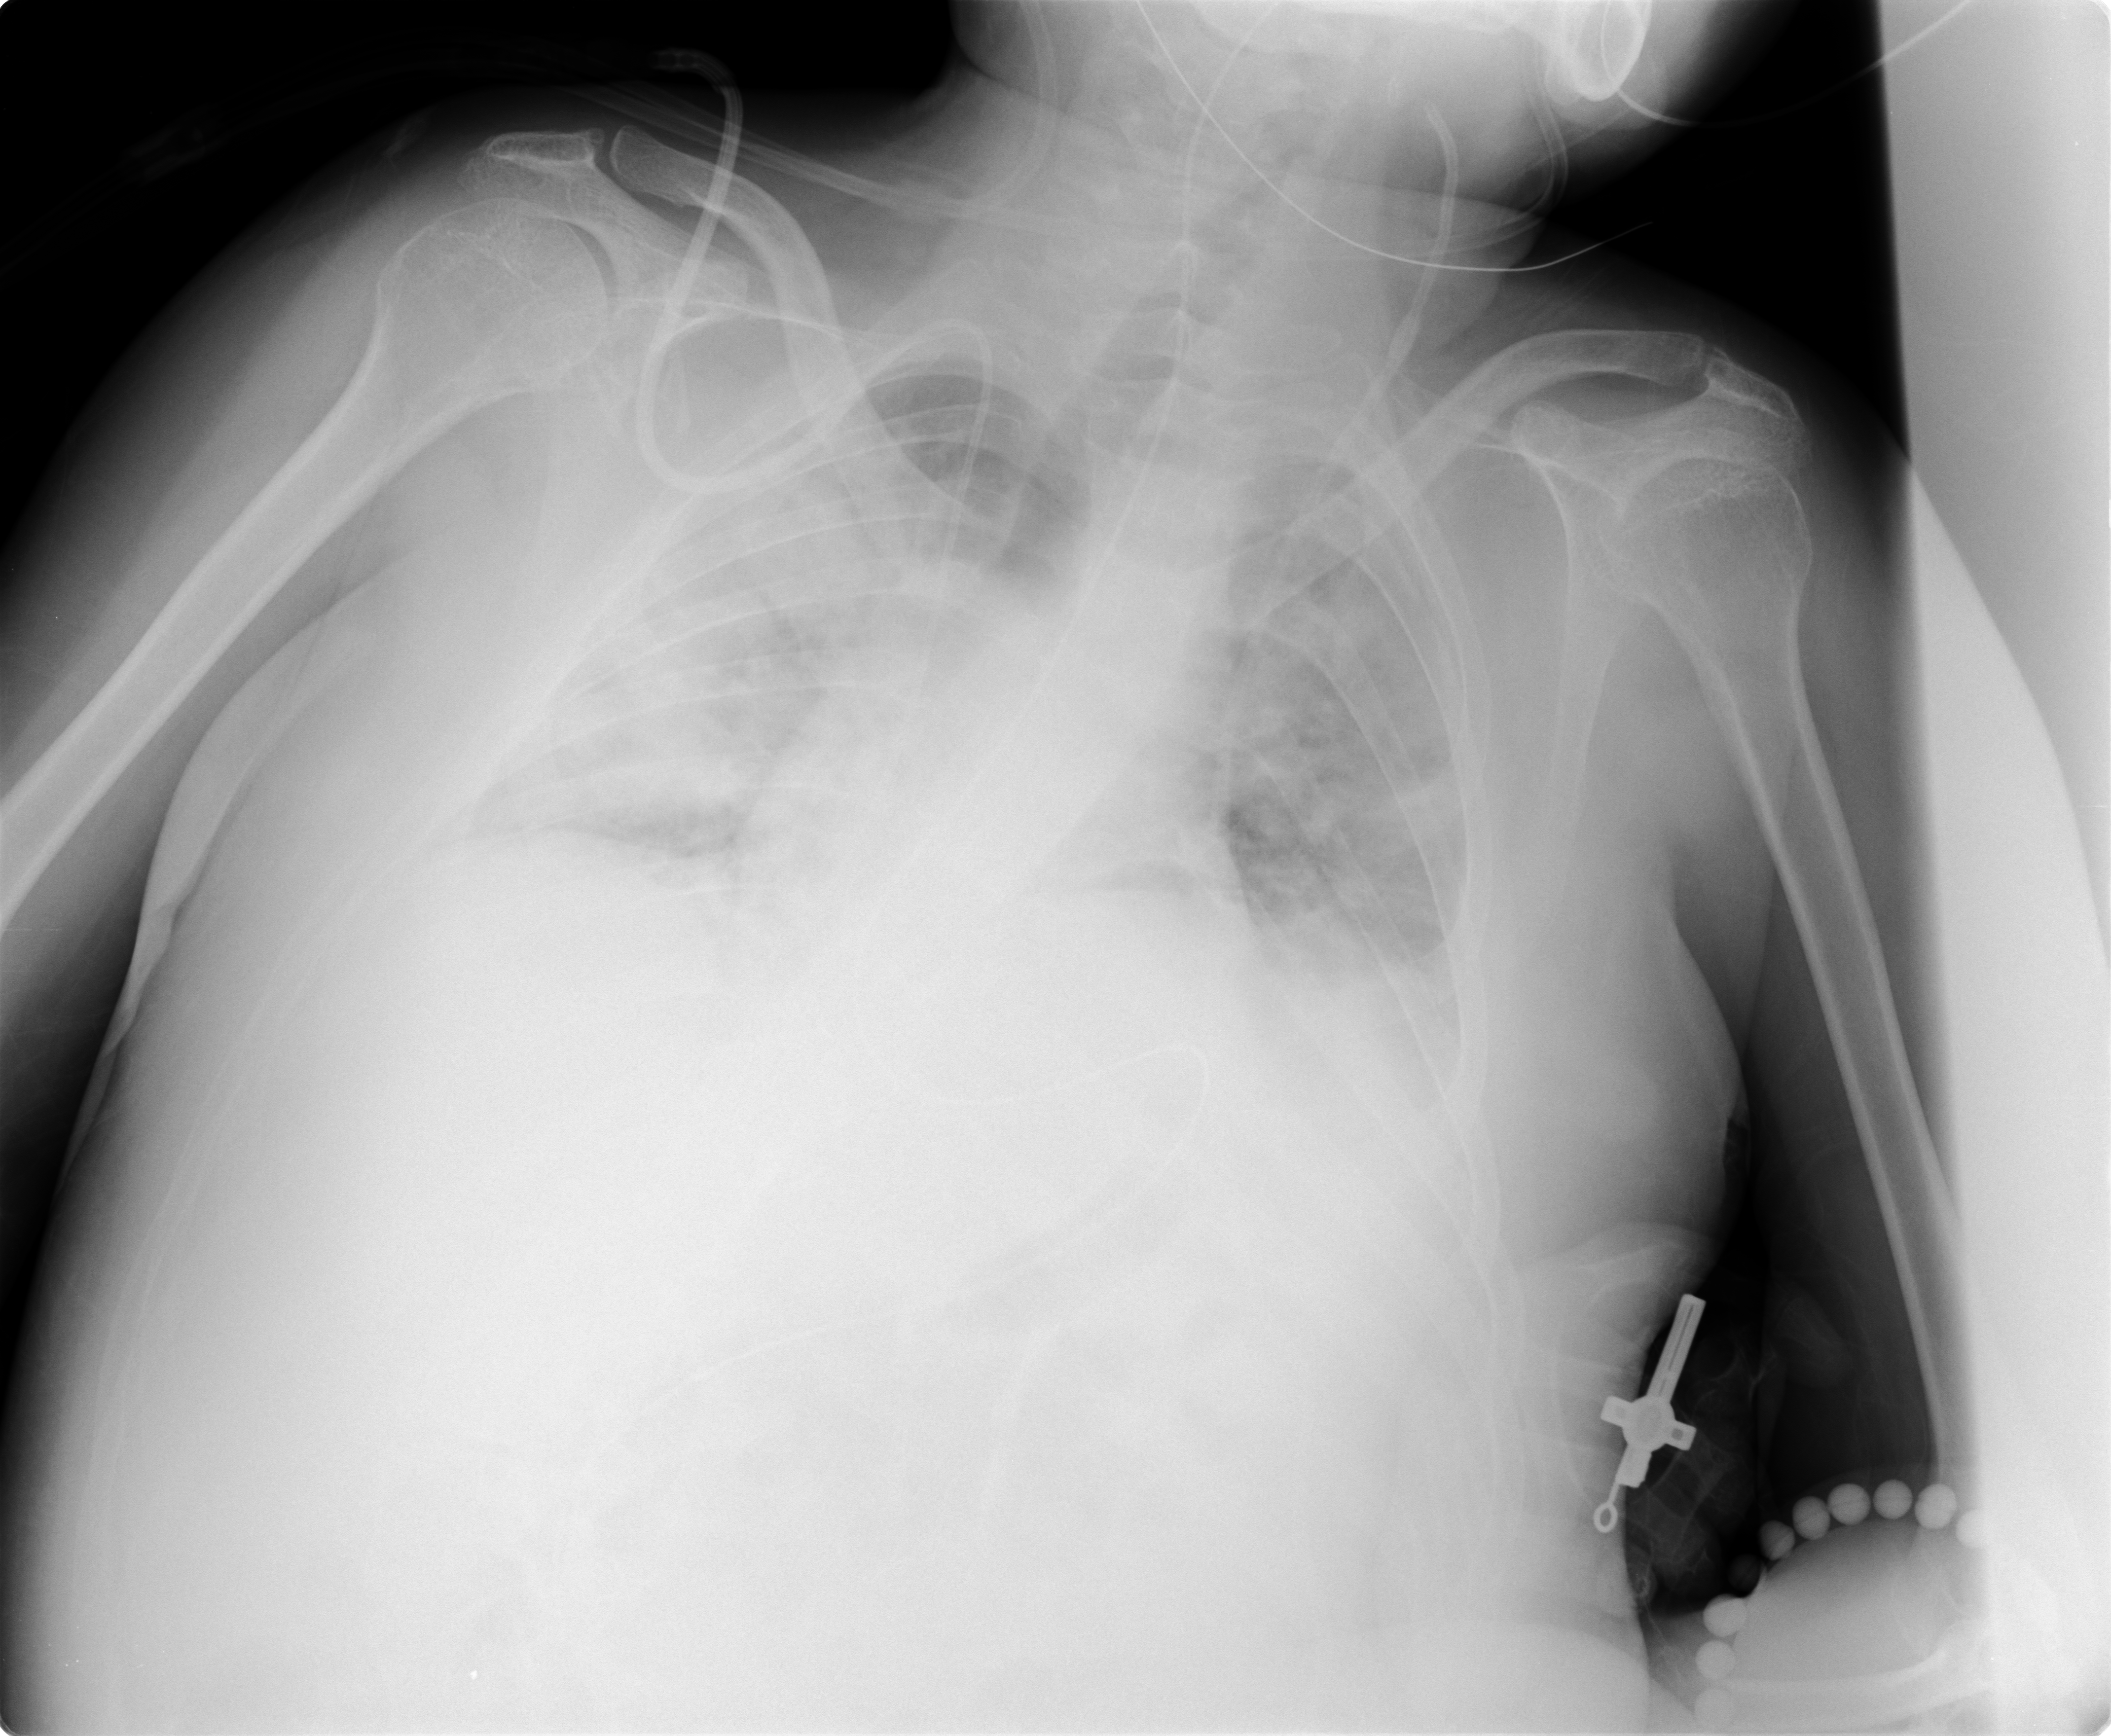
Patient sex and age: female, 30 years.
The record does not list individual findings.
Radiograph of the thorax.
A radiological abnormality was recorded on review by radiologists.
A nasopharyngeal swab confirmed SARS-CoV-2 infection in this patient.